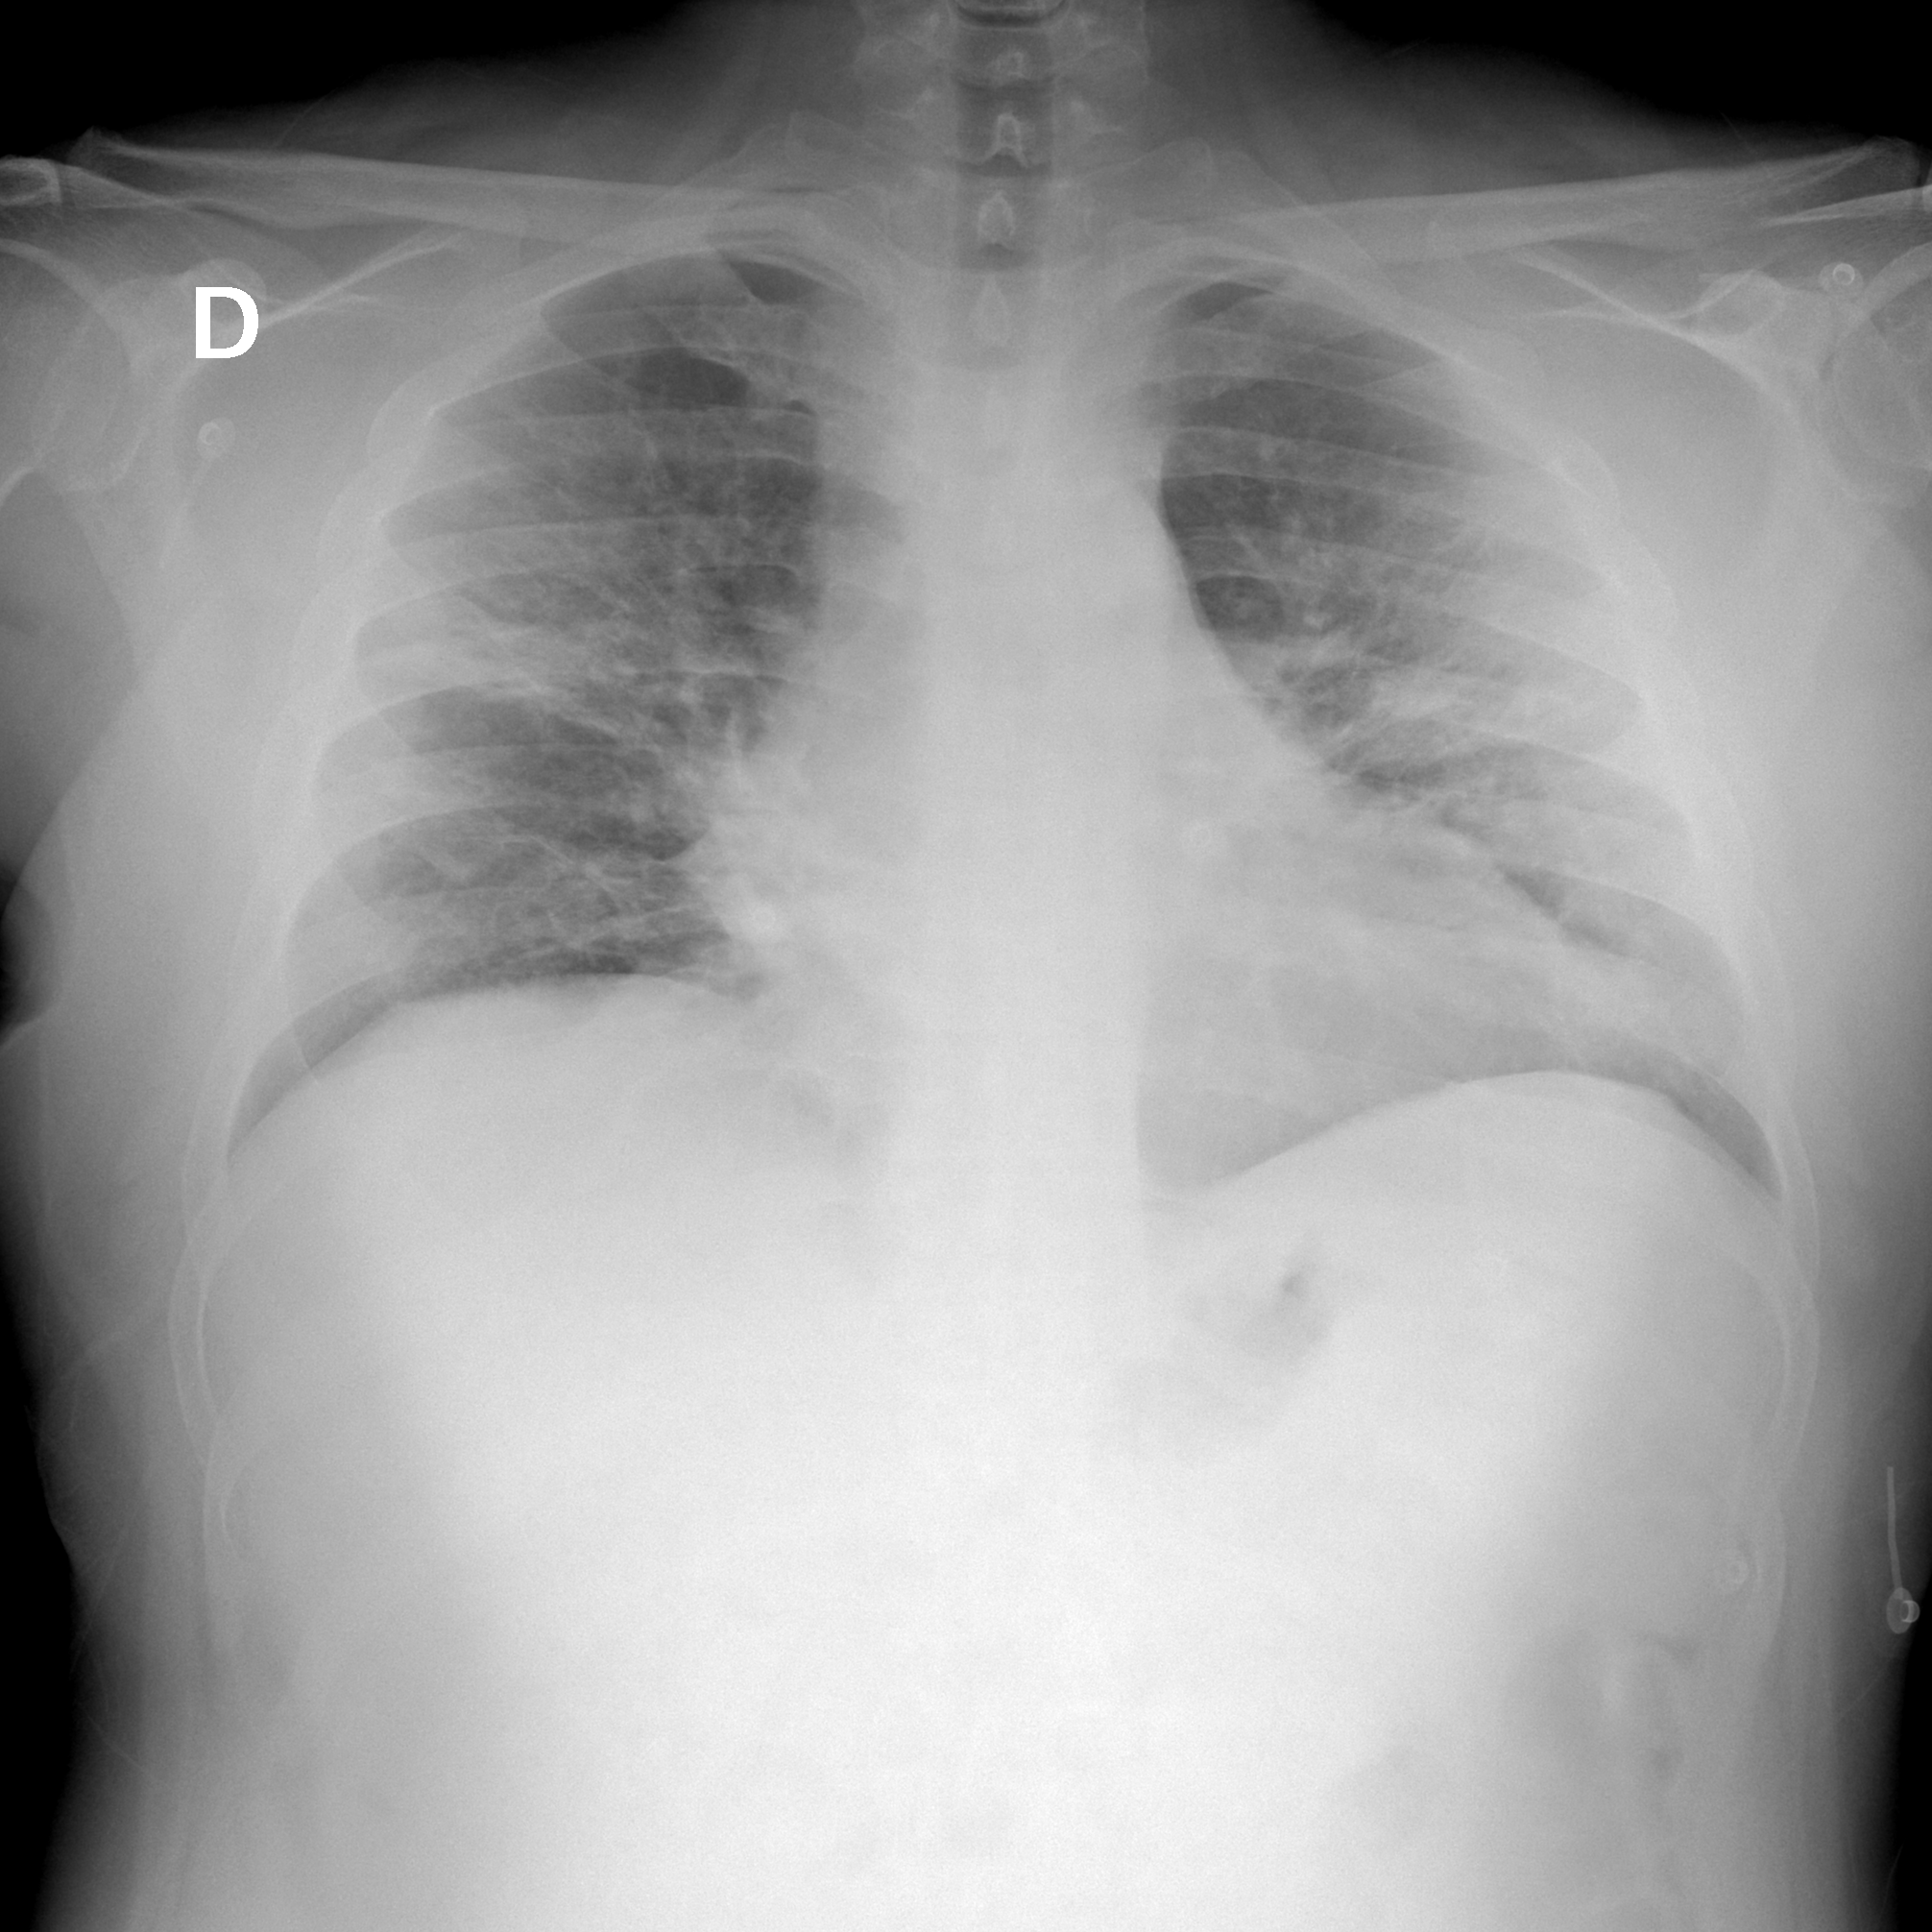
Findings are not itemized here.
Plain film of the chest, anteroposterior (AP) view.
The patient tested positive for COVID-19 on a nasopharyngeal swab.